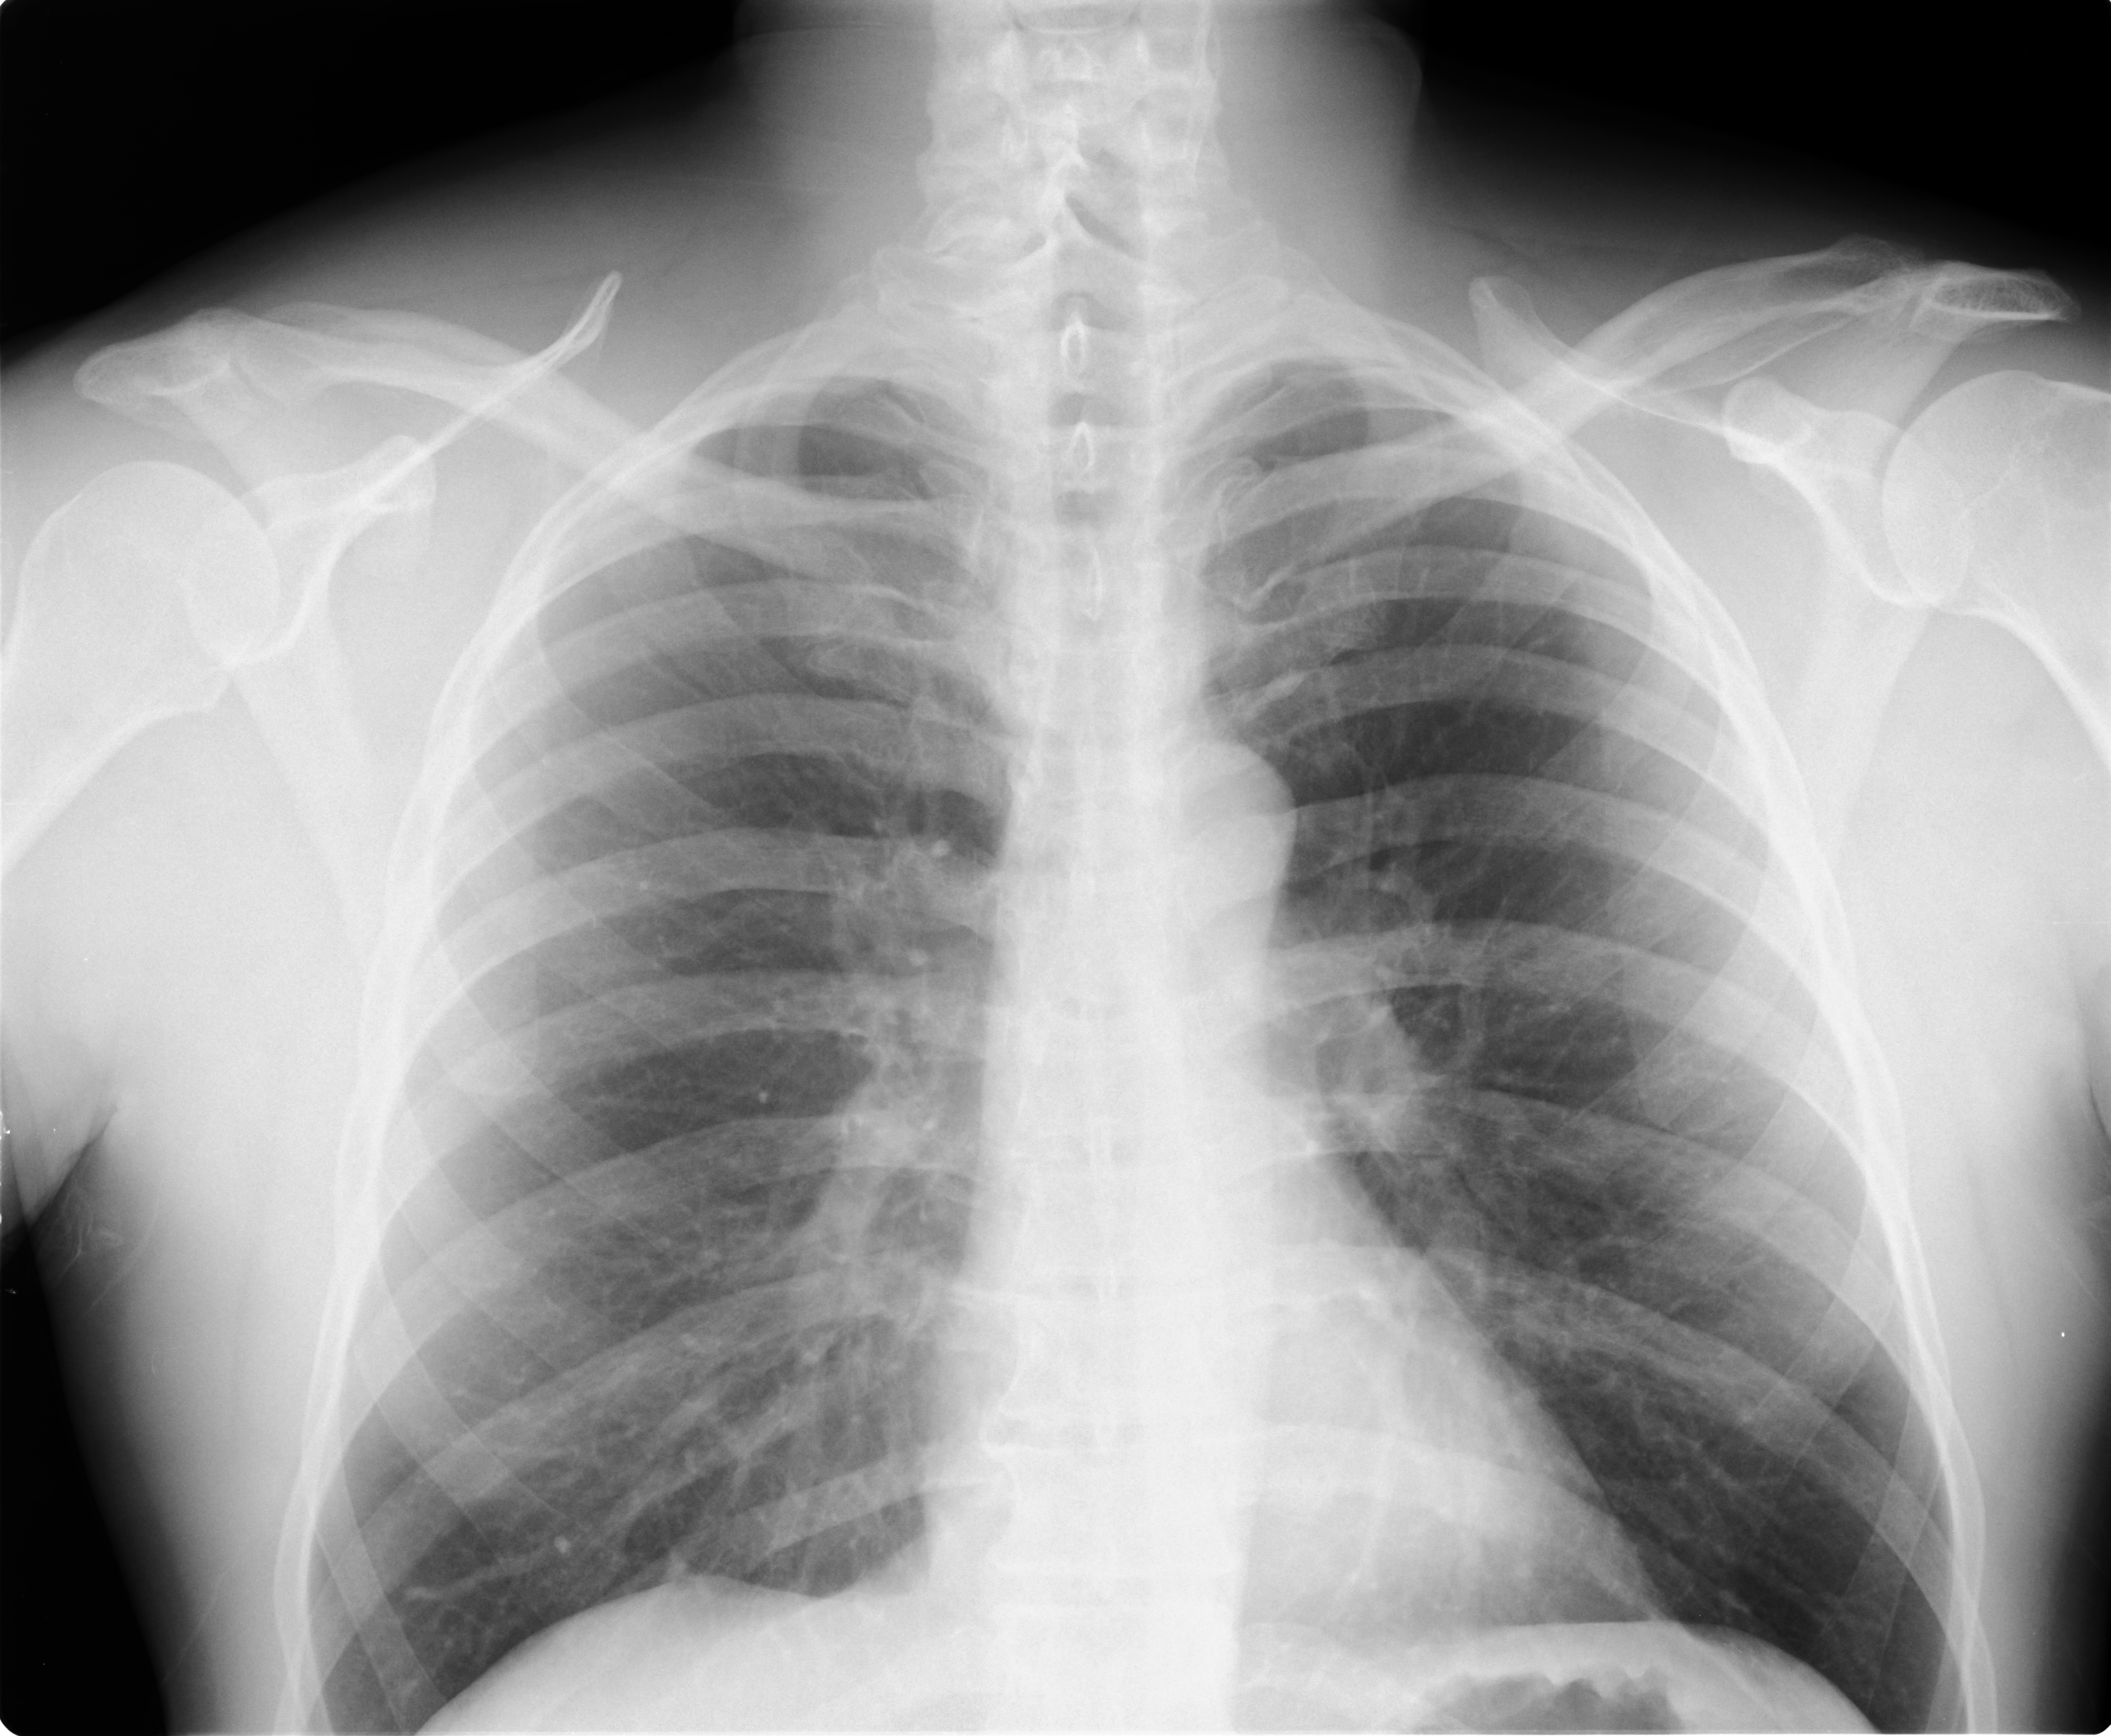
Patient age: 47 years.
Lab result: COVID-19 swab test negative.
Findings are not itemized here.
{
  "exam": "CXR",
  "sex": "male",
  "radiologist_review": "no apparent lung abnormality"
}